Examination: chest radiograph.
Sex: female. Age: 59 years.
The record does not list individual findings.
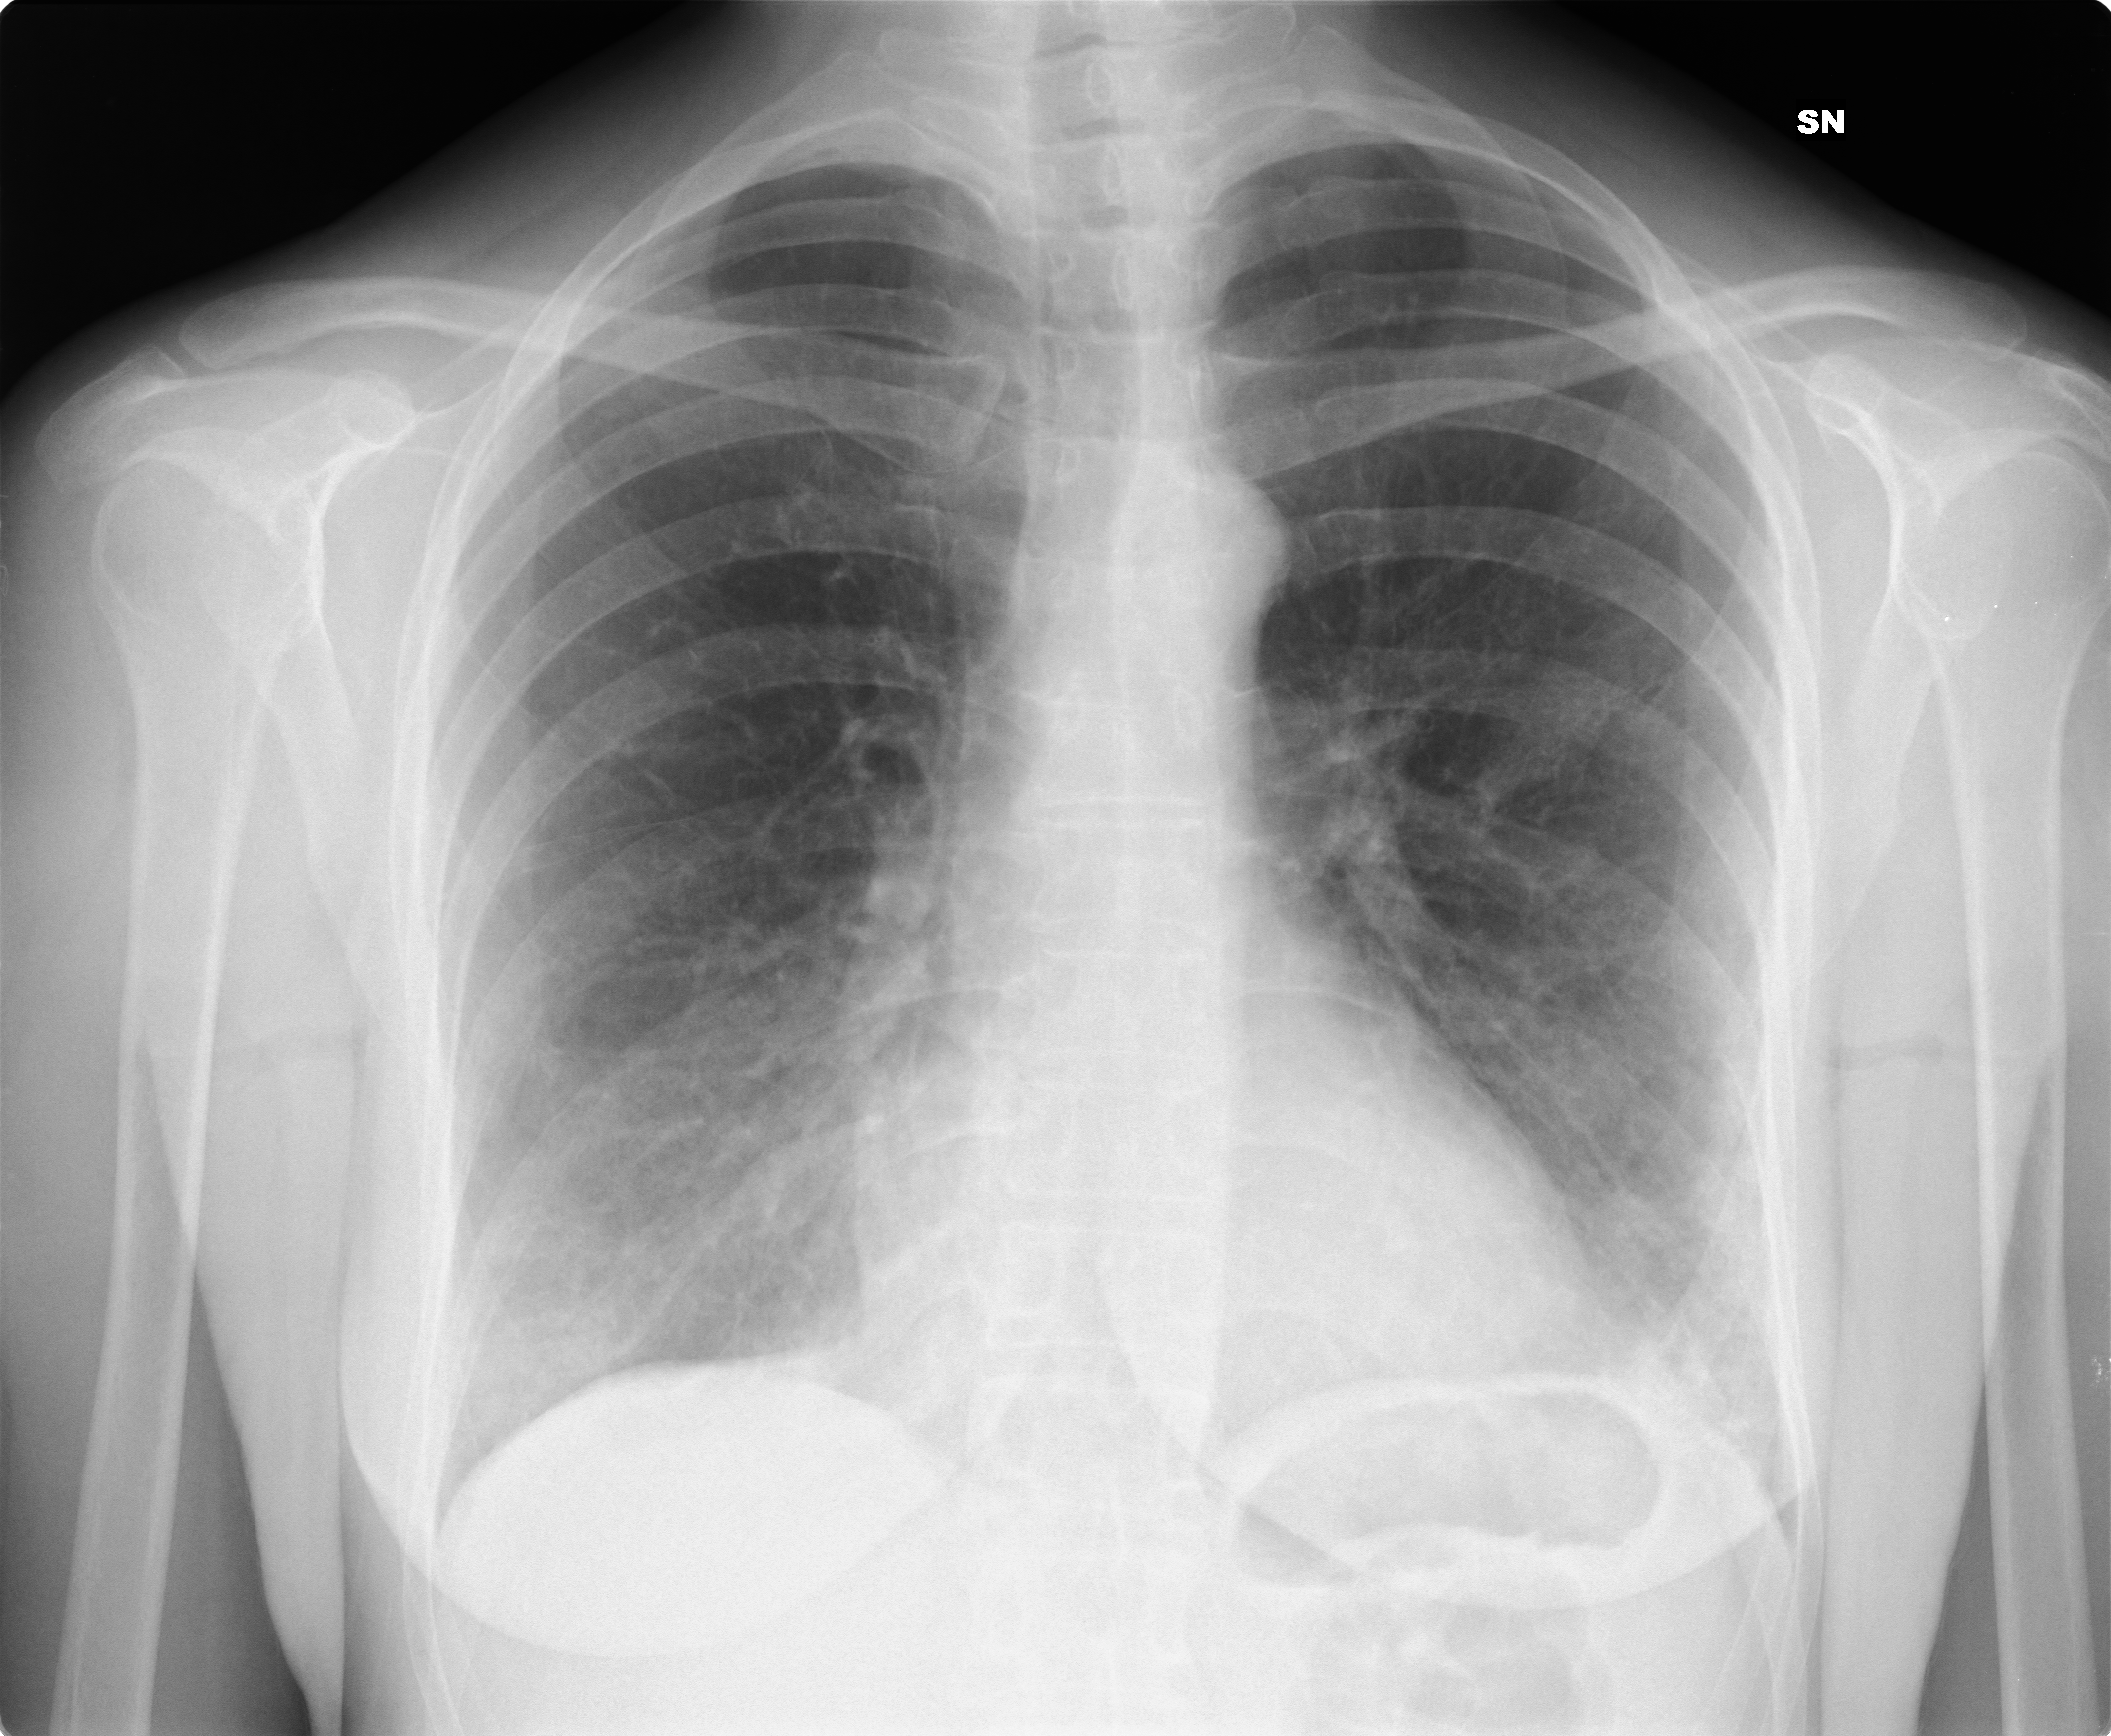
The nasopharyngeal swab was positive for SARS-CoV-2.
Radiologists recorded an abnormal finding.